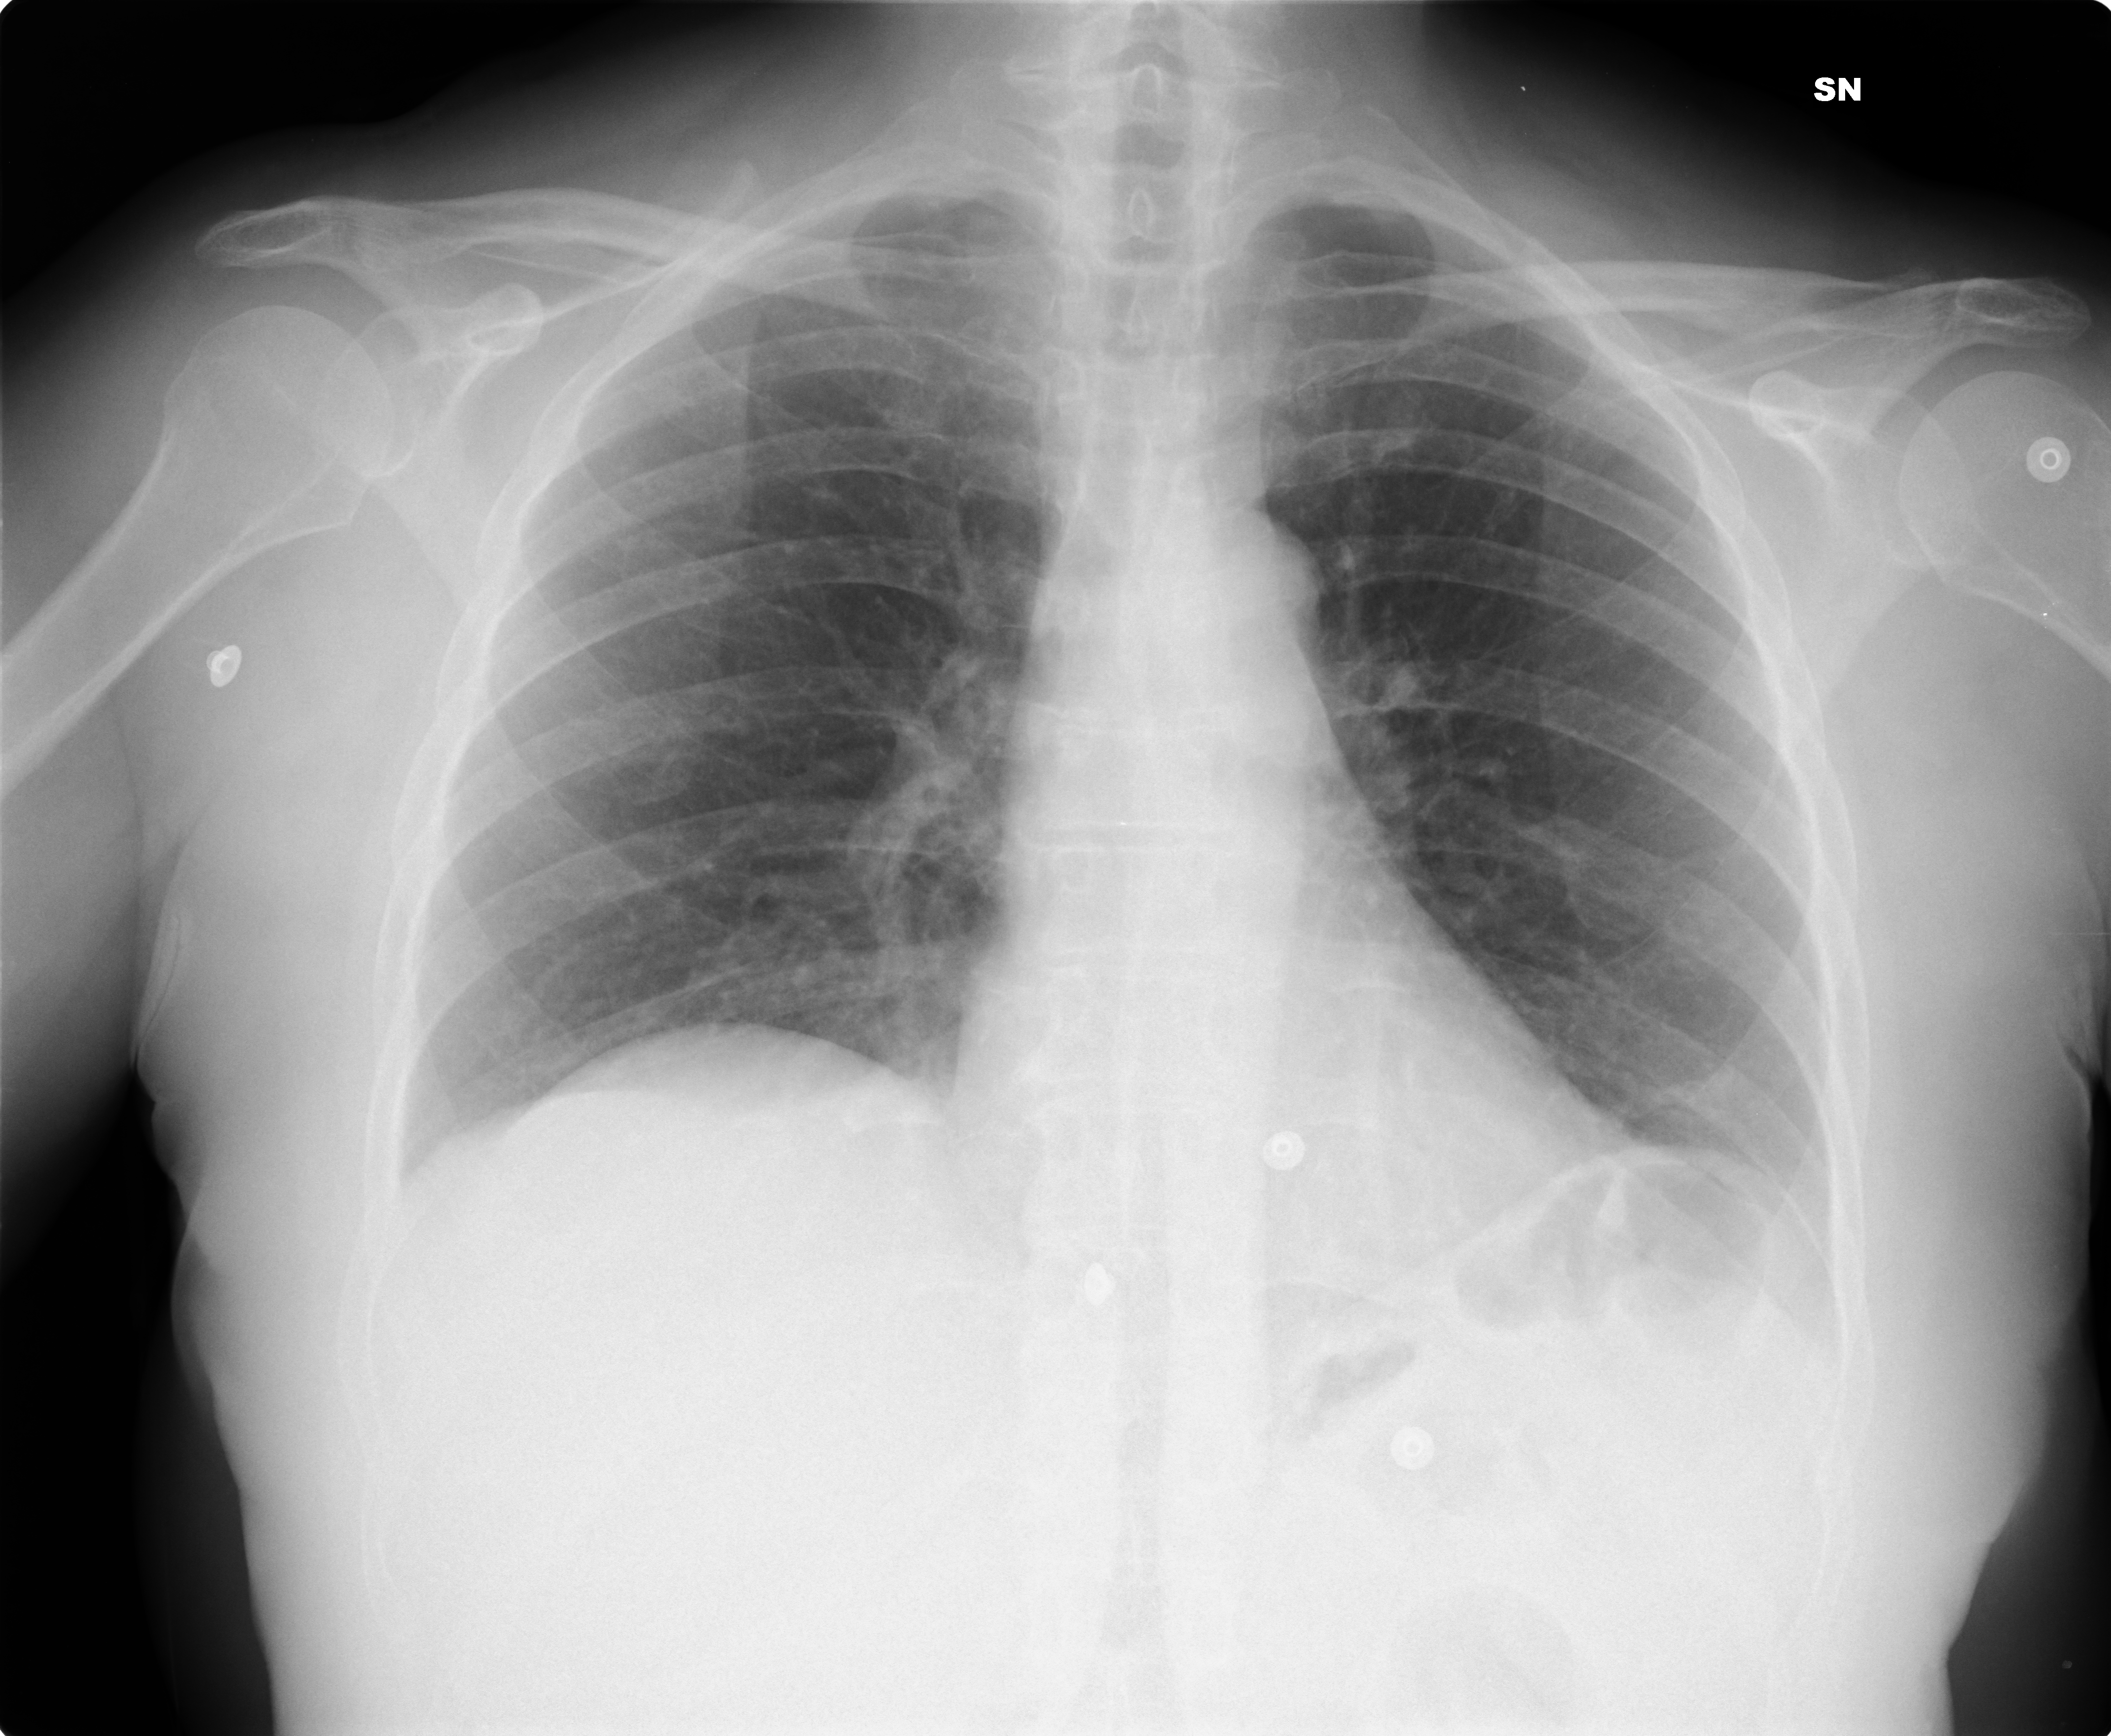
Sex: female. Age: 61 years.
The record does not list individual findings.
Plain film of the chest.
The patient tested negative for COVID-19 on a nasopharyngeal swab.
The radiologists saw no apparent lung abnormality.